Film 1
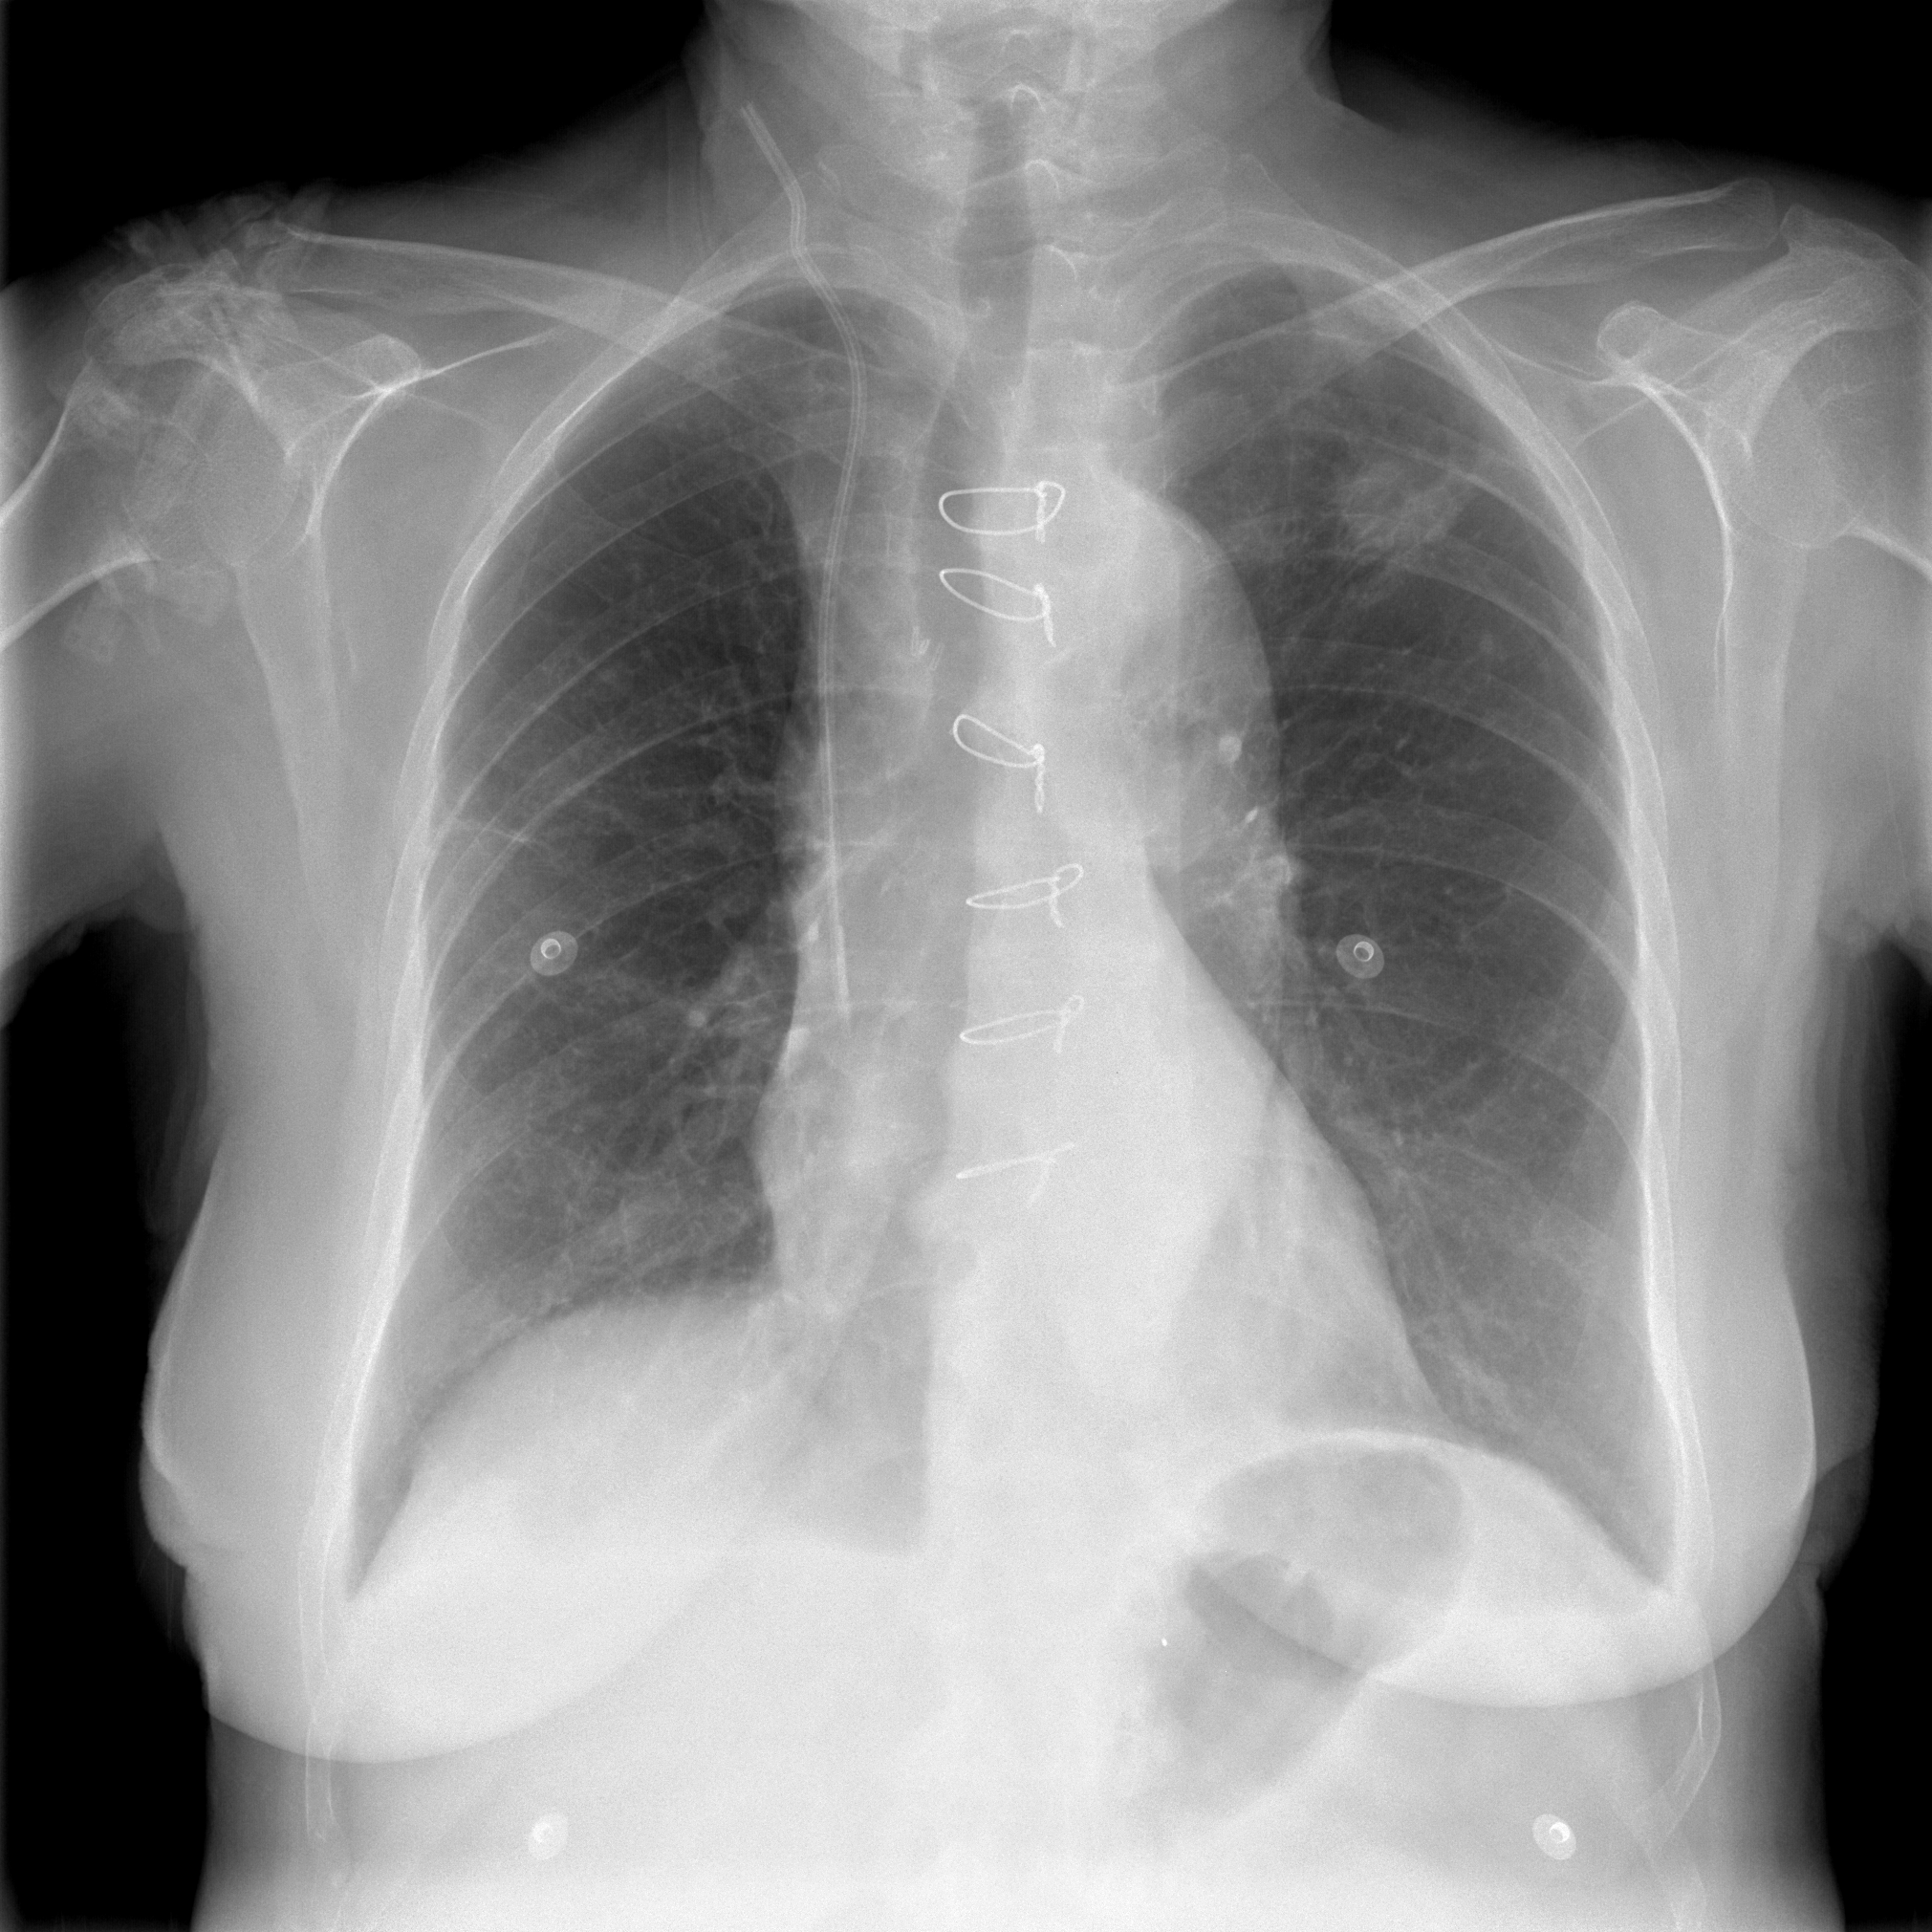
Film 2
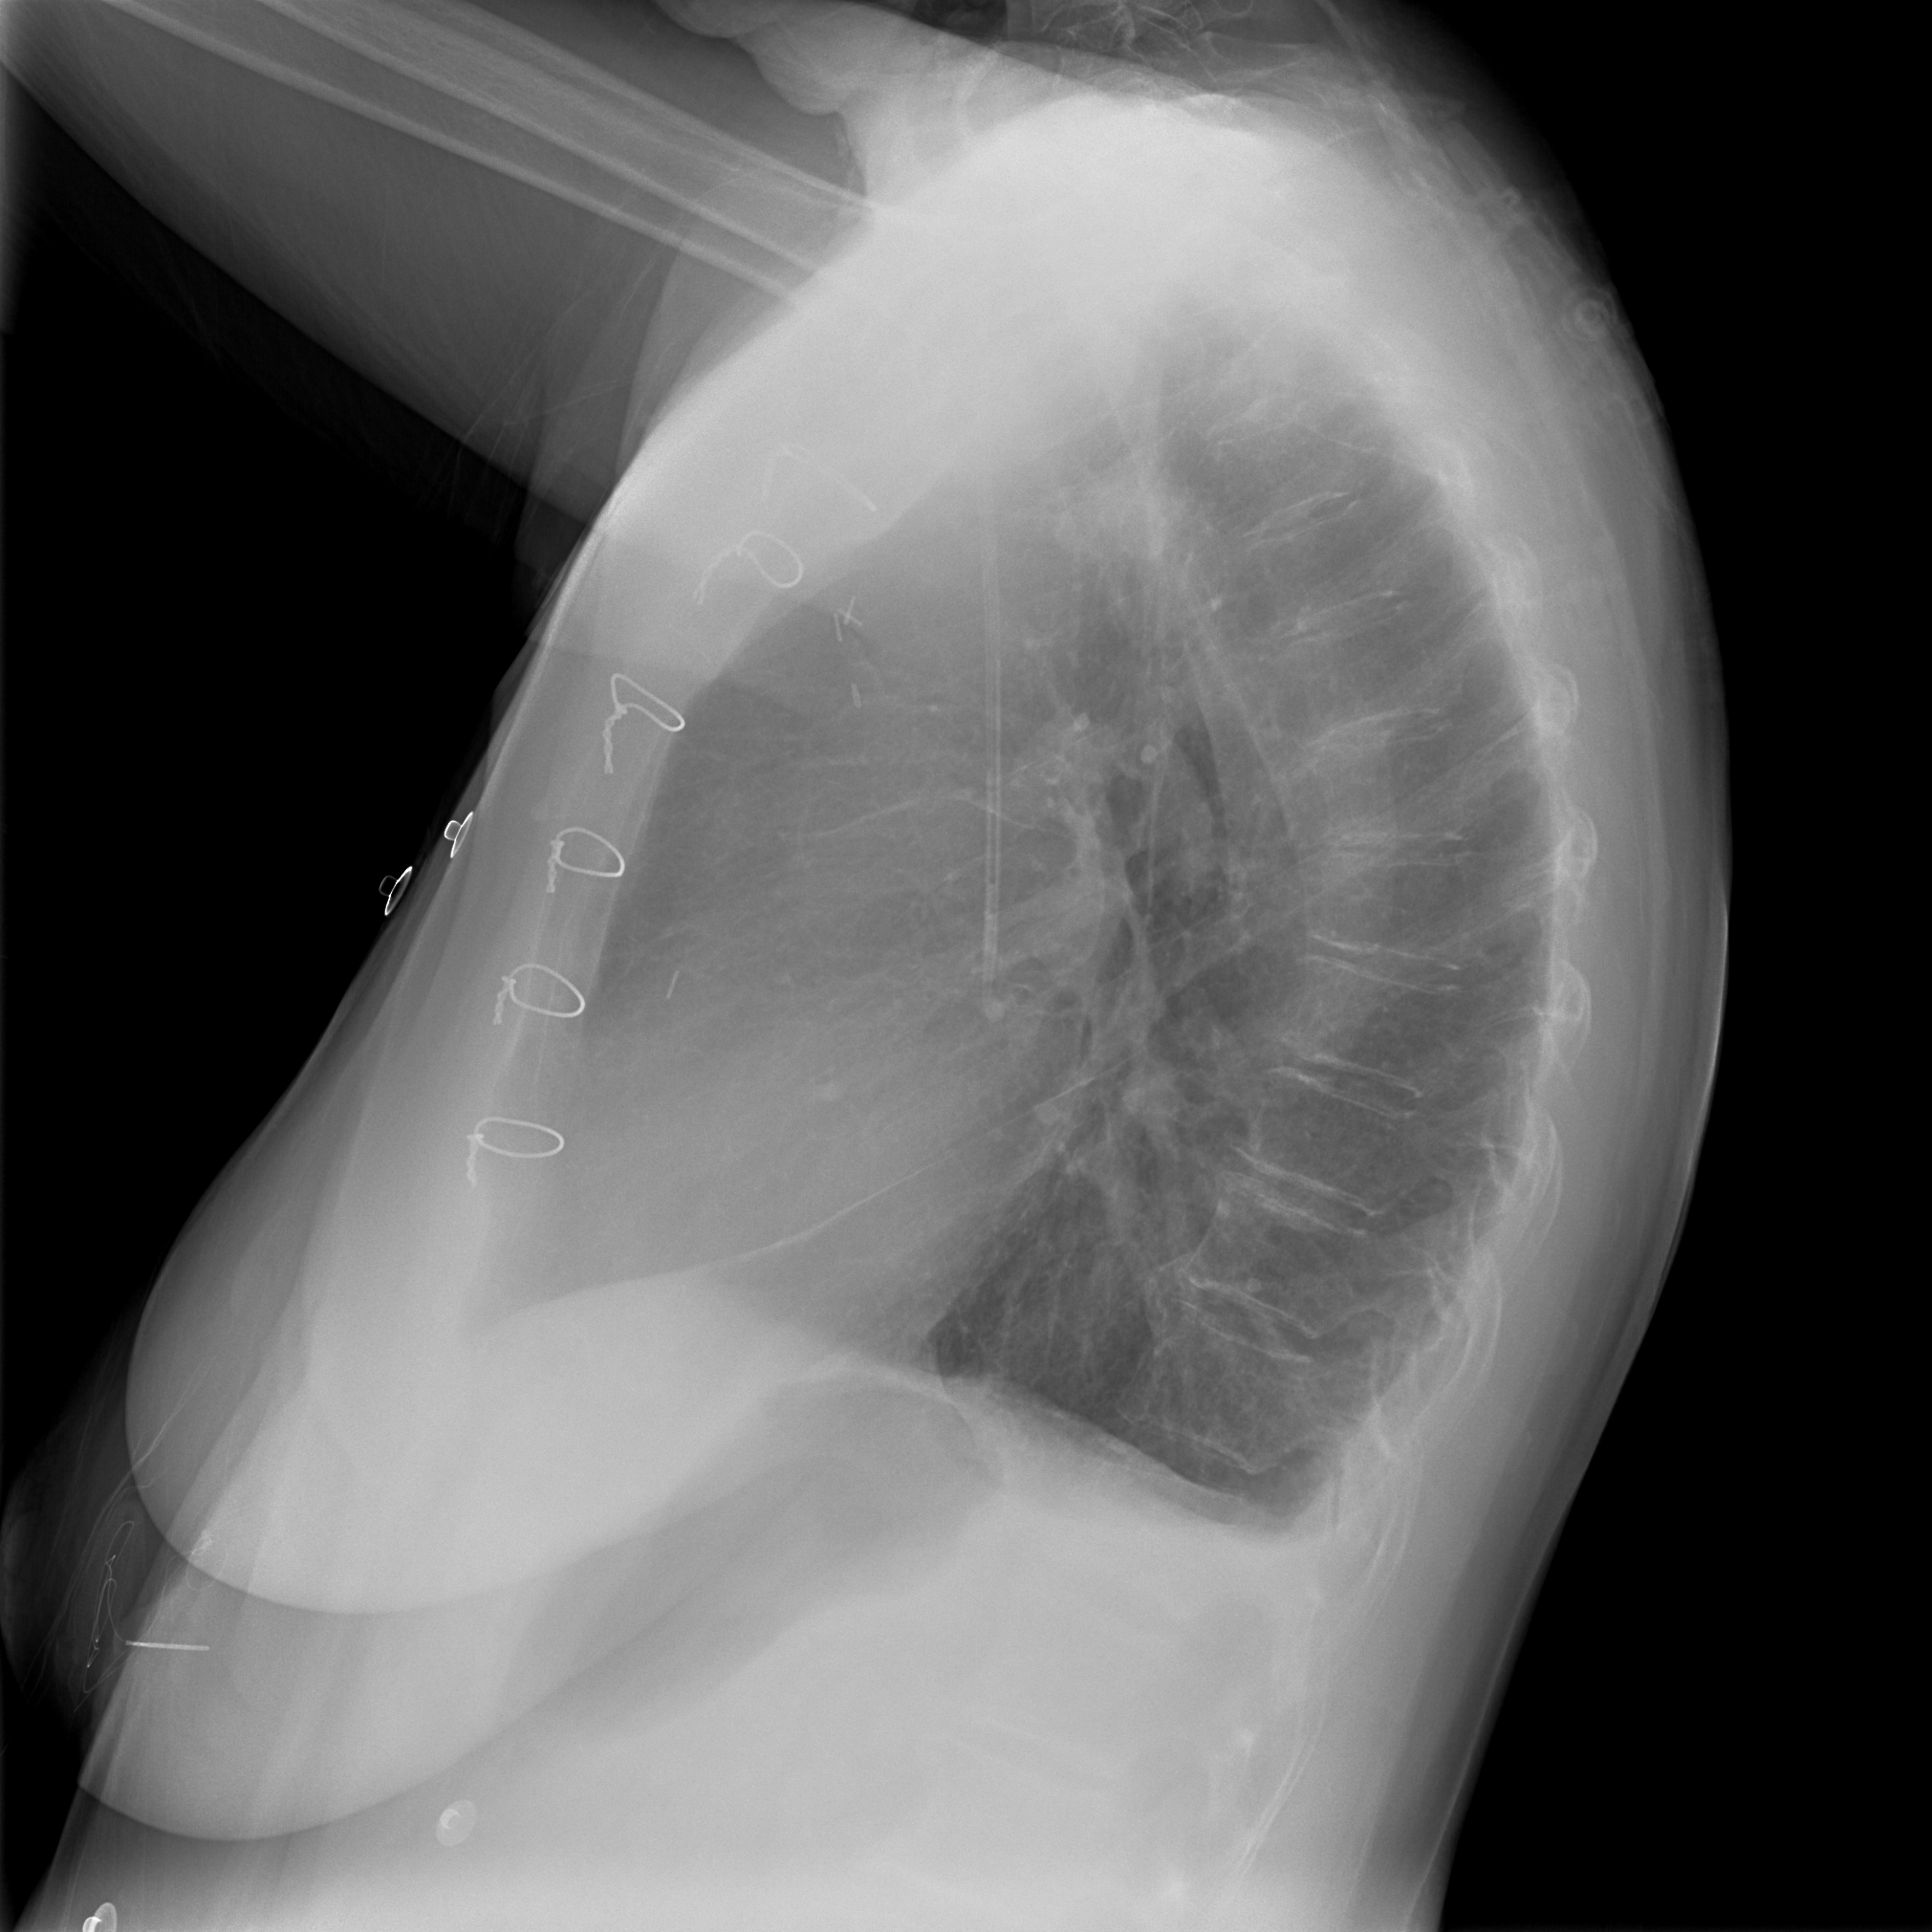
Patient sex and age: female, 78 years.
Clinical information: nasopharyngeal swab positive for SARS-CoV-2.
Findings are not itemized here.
Chest radiographs from one examination: PA (Film 1), lateral (Film 2).
According to the record, there is no apparent lung pathology.